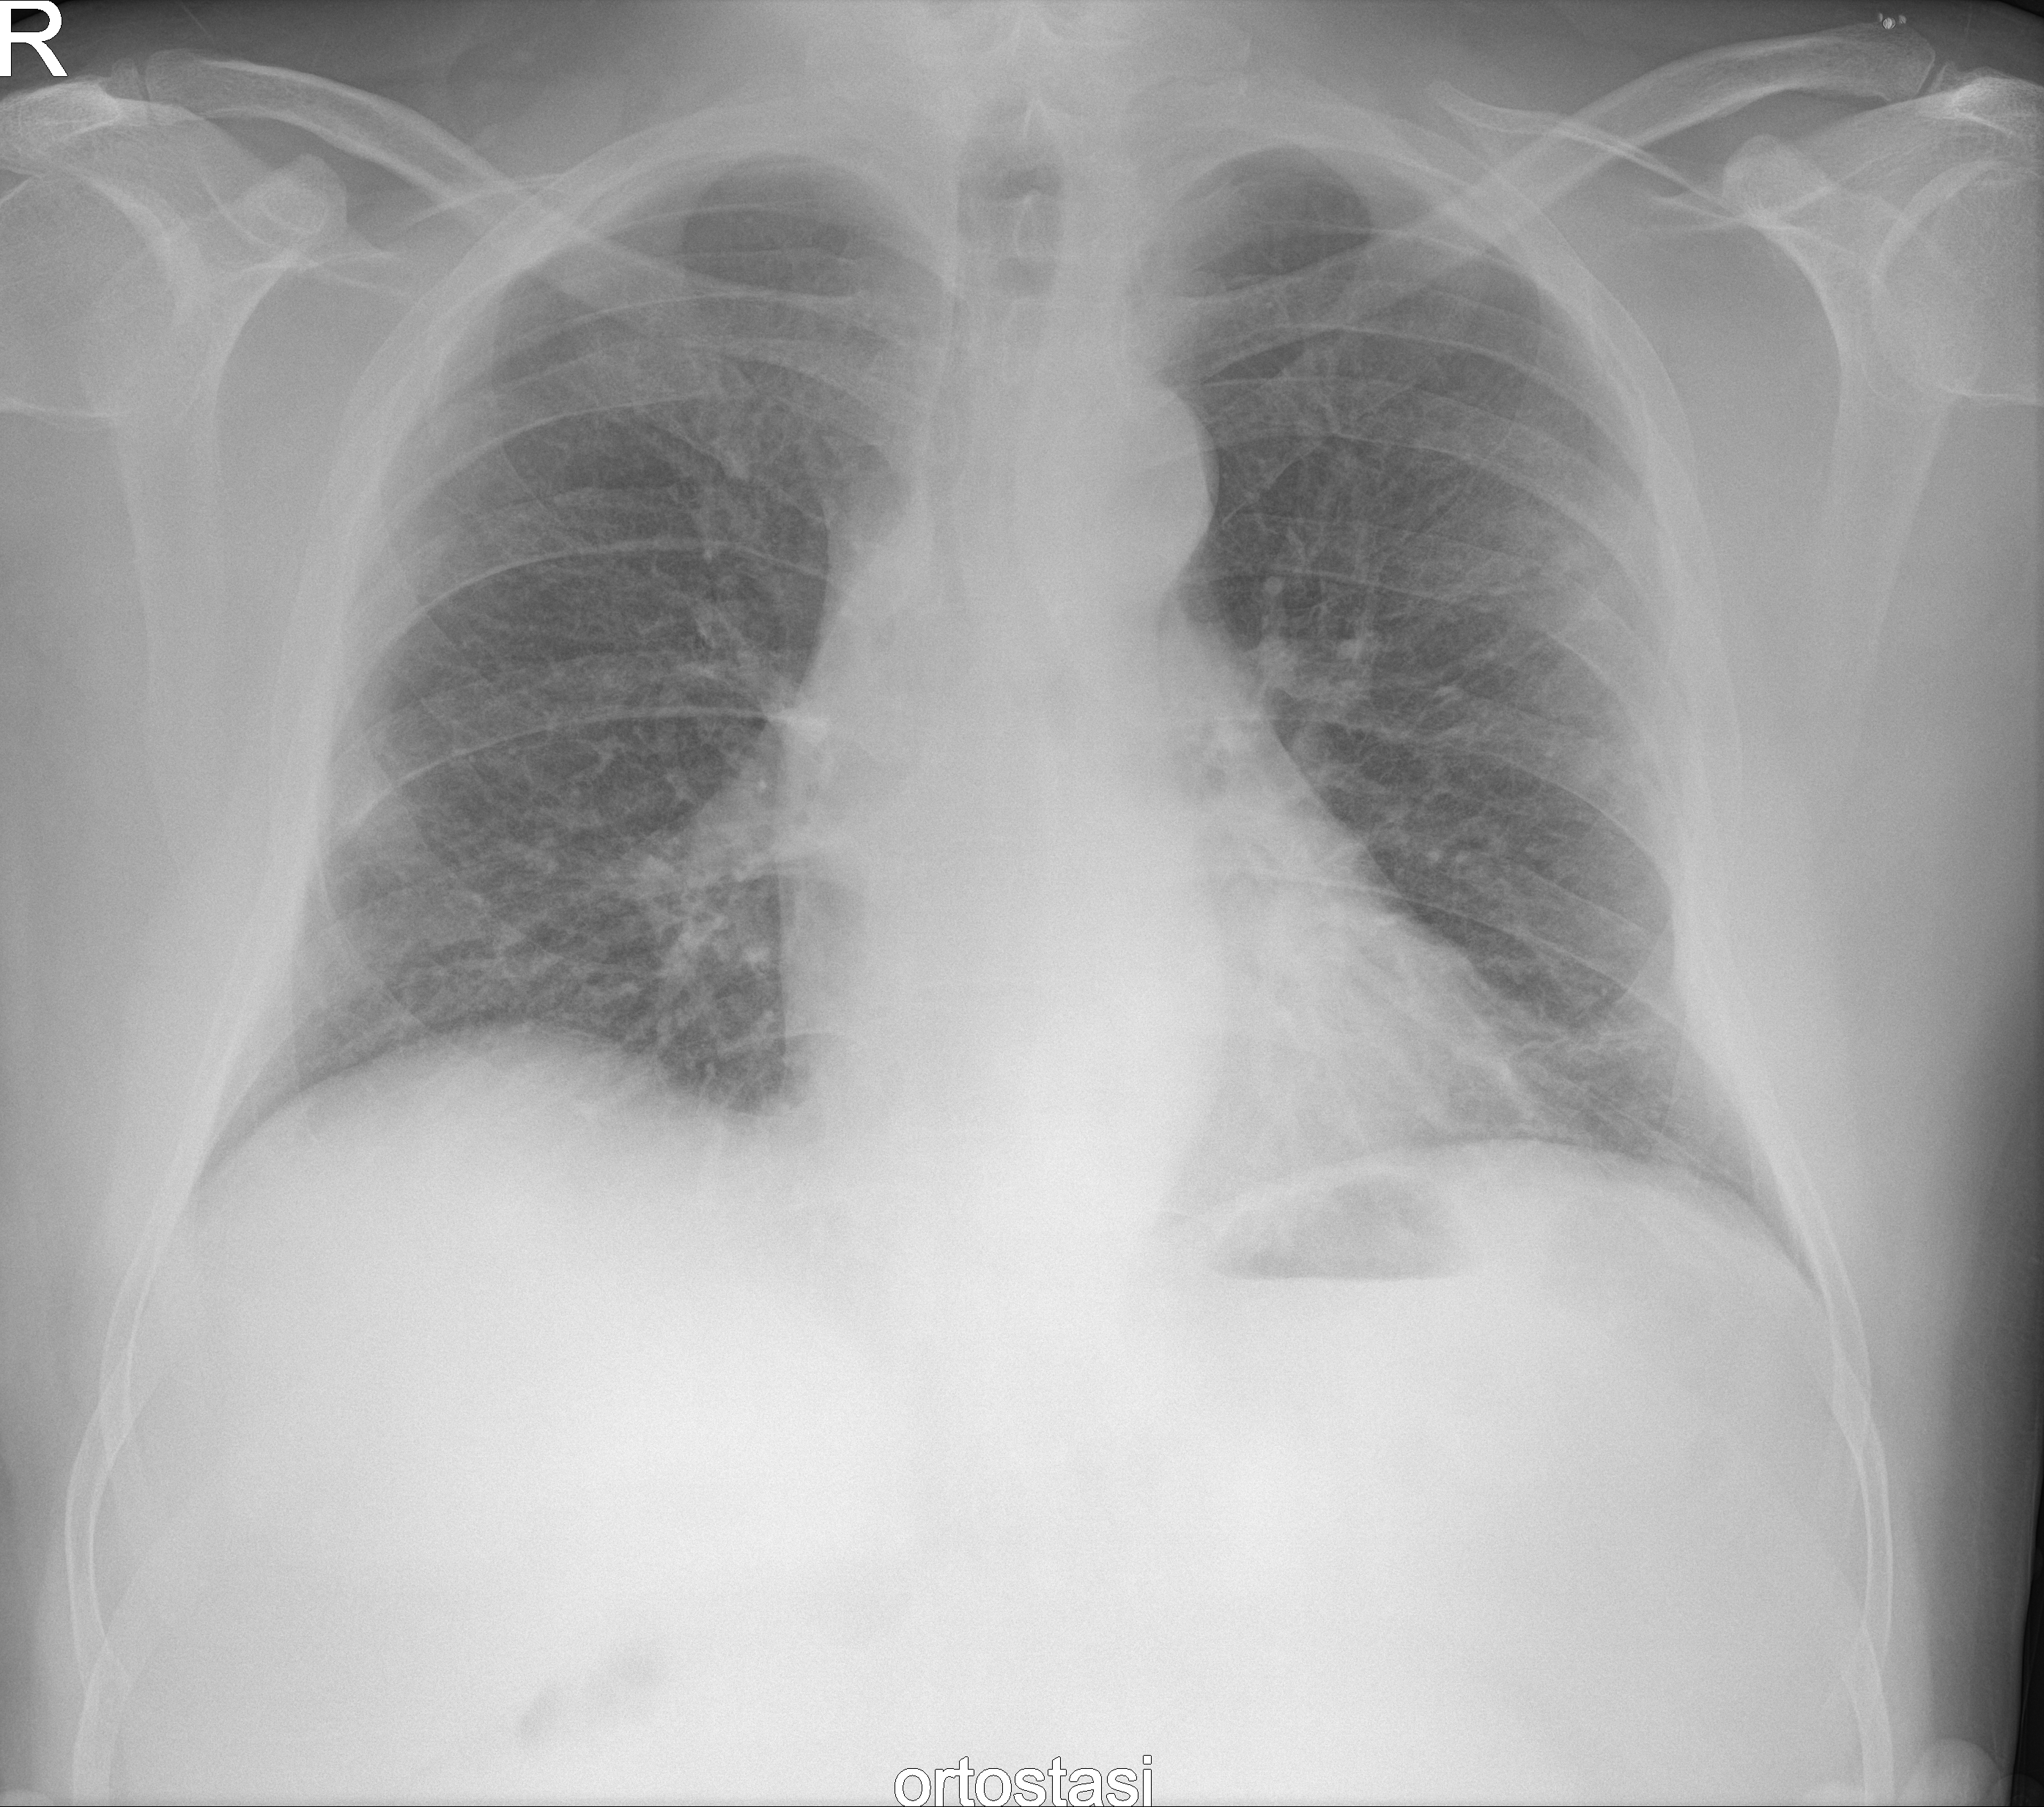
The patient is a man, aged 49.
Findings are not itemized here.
Examination: chest radiograph, single PA view.
COVID-19 swab result:
Positive.